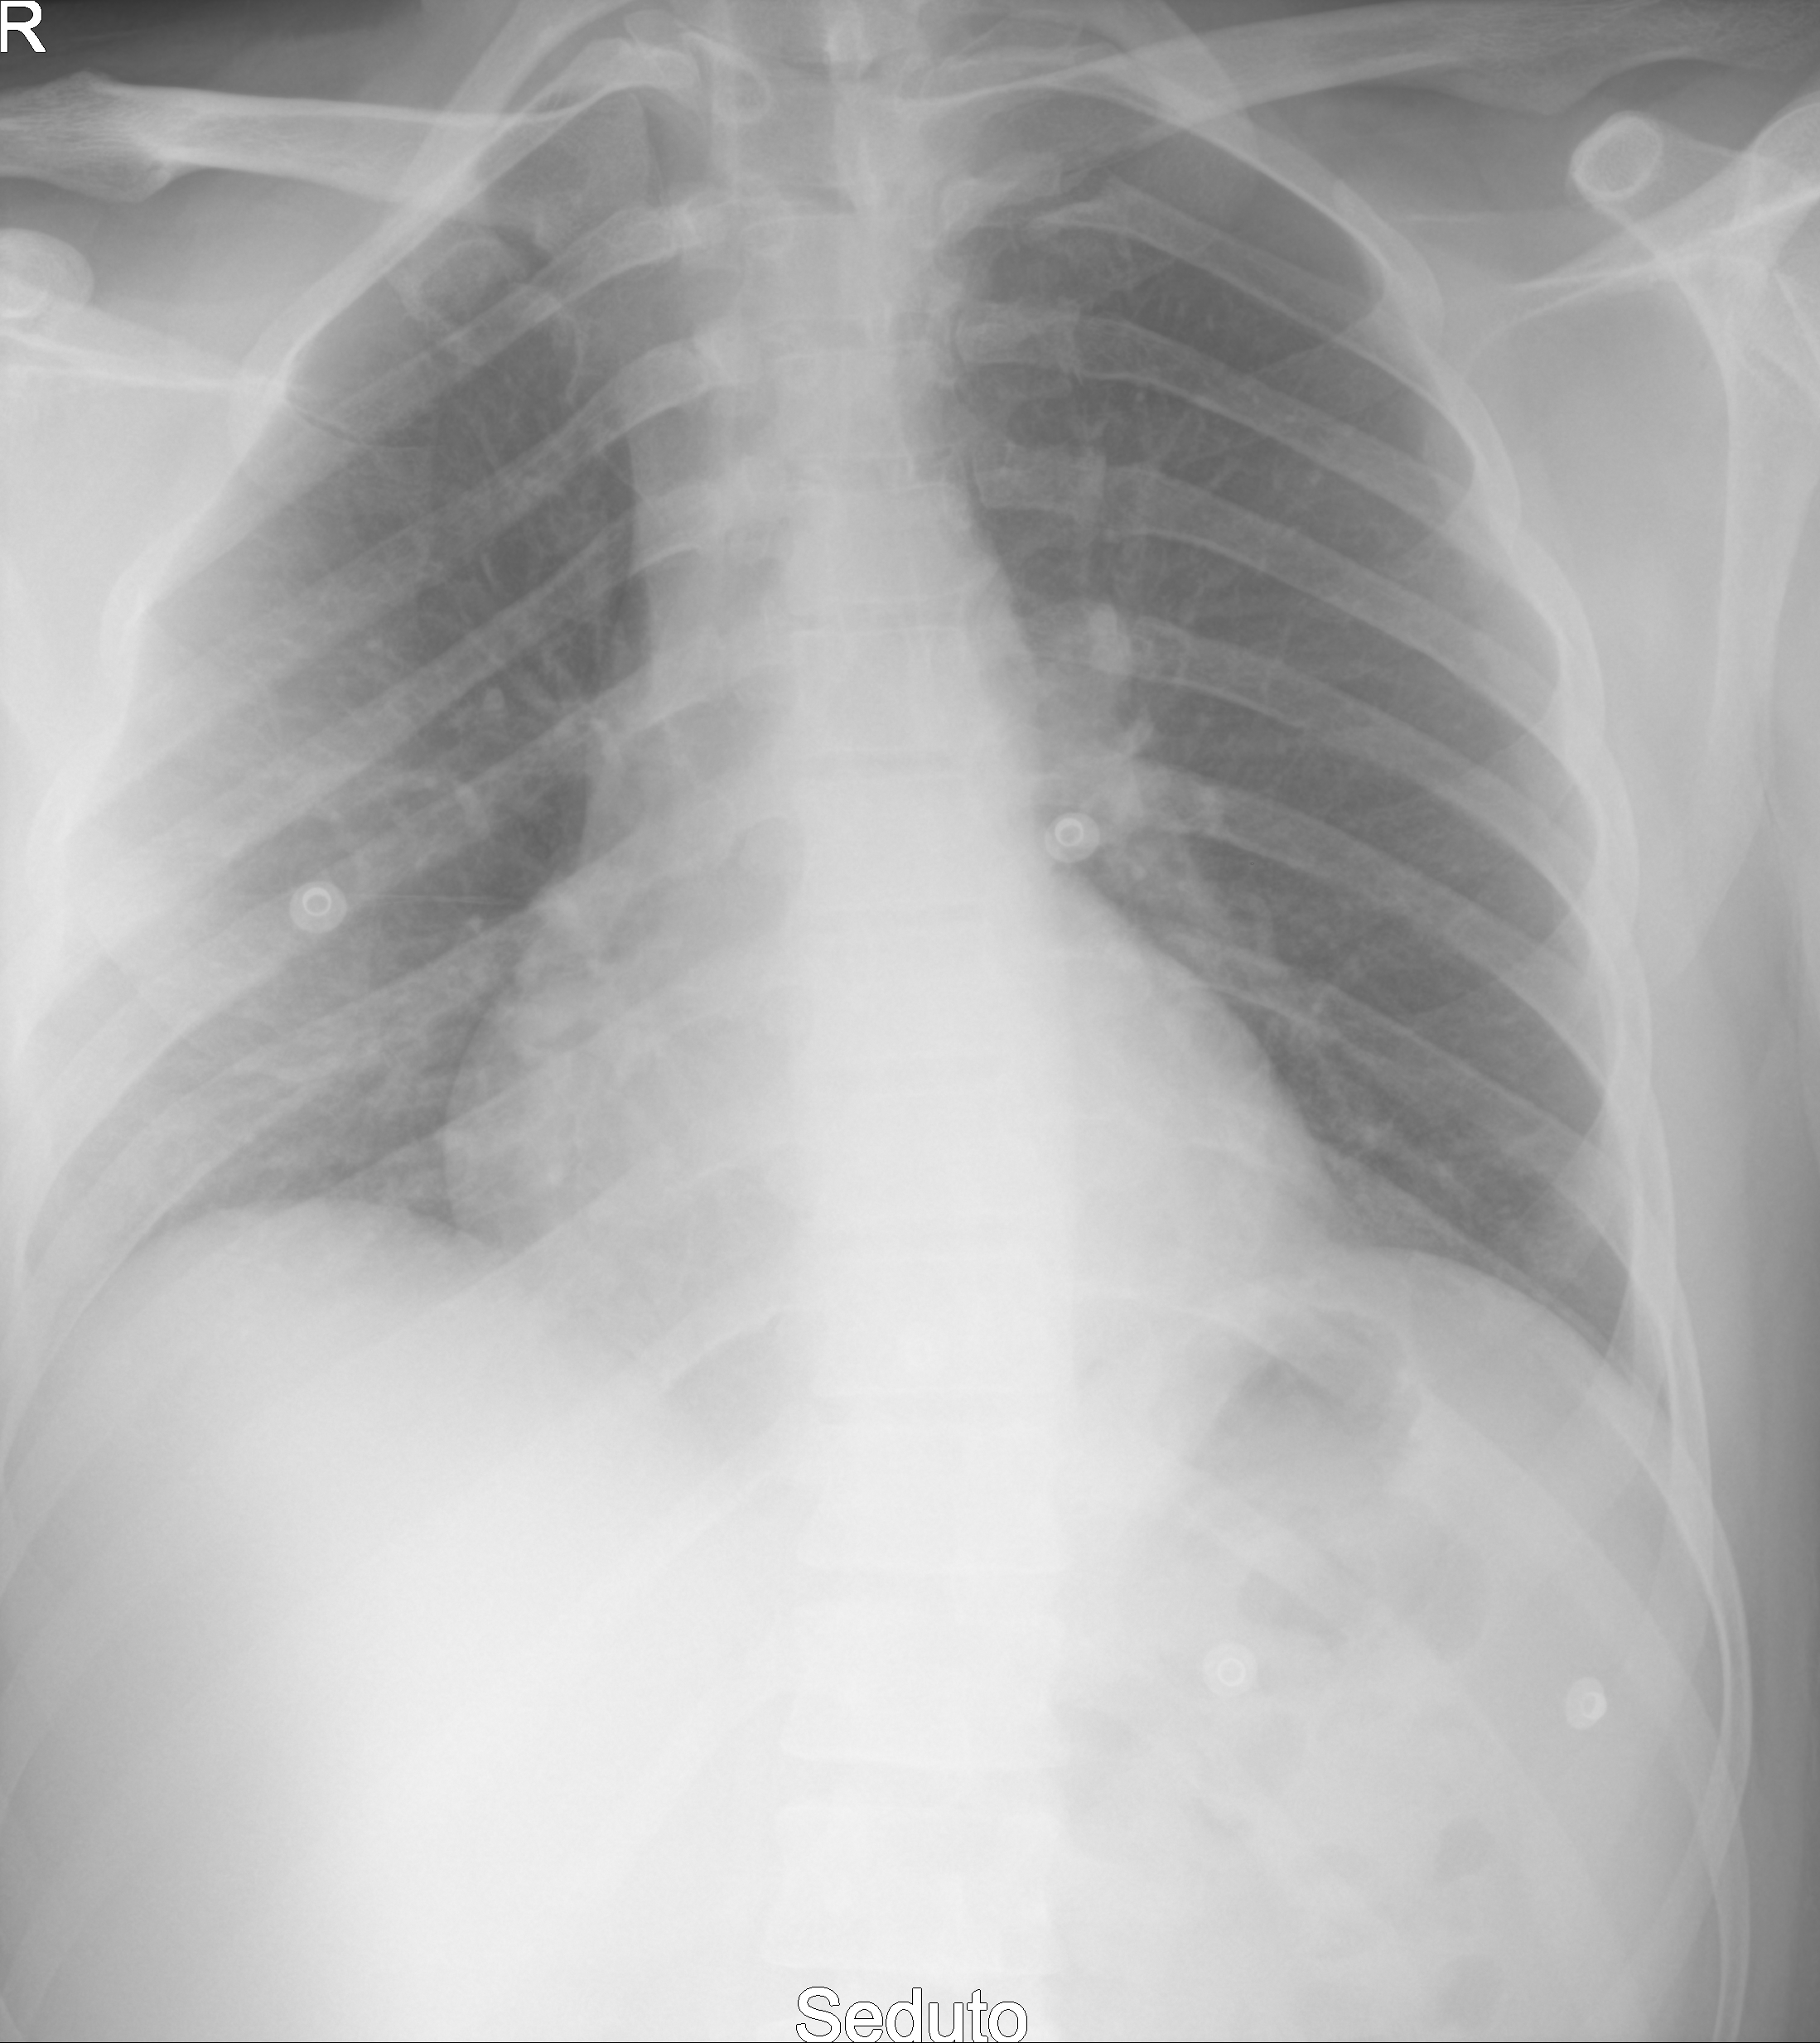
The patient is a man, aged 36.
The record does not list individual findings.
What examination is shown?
This is a chest radiograph in the anteroposterior (AP) projection.
The nasopharyngeal swab was positive for SARS-CoV-2.